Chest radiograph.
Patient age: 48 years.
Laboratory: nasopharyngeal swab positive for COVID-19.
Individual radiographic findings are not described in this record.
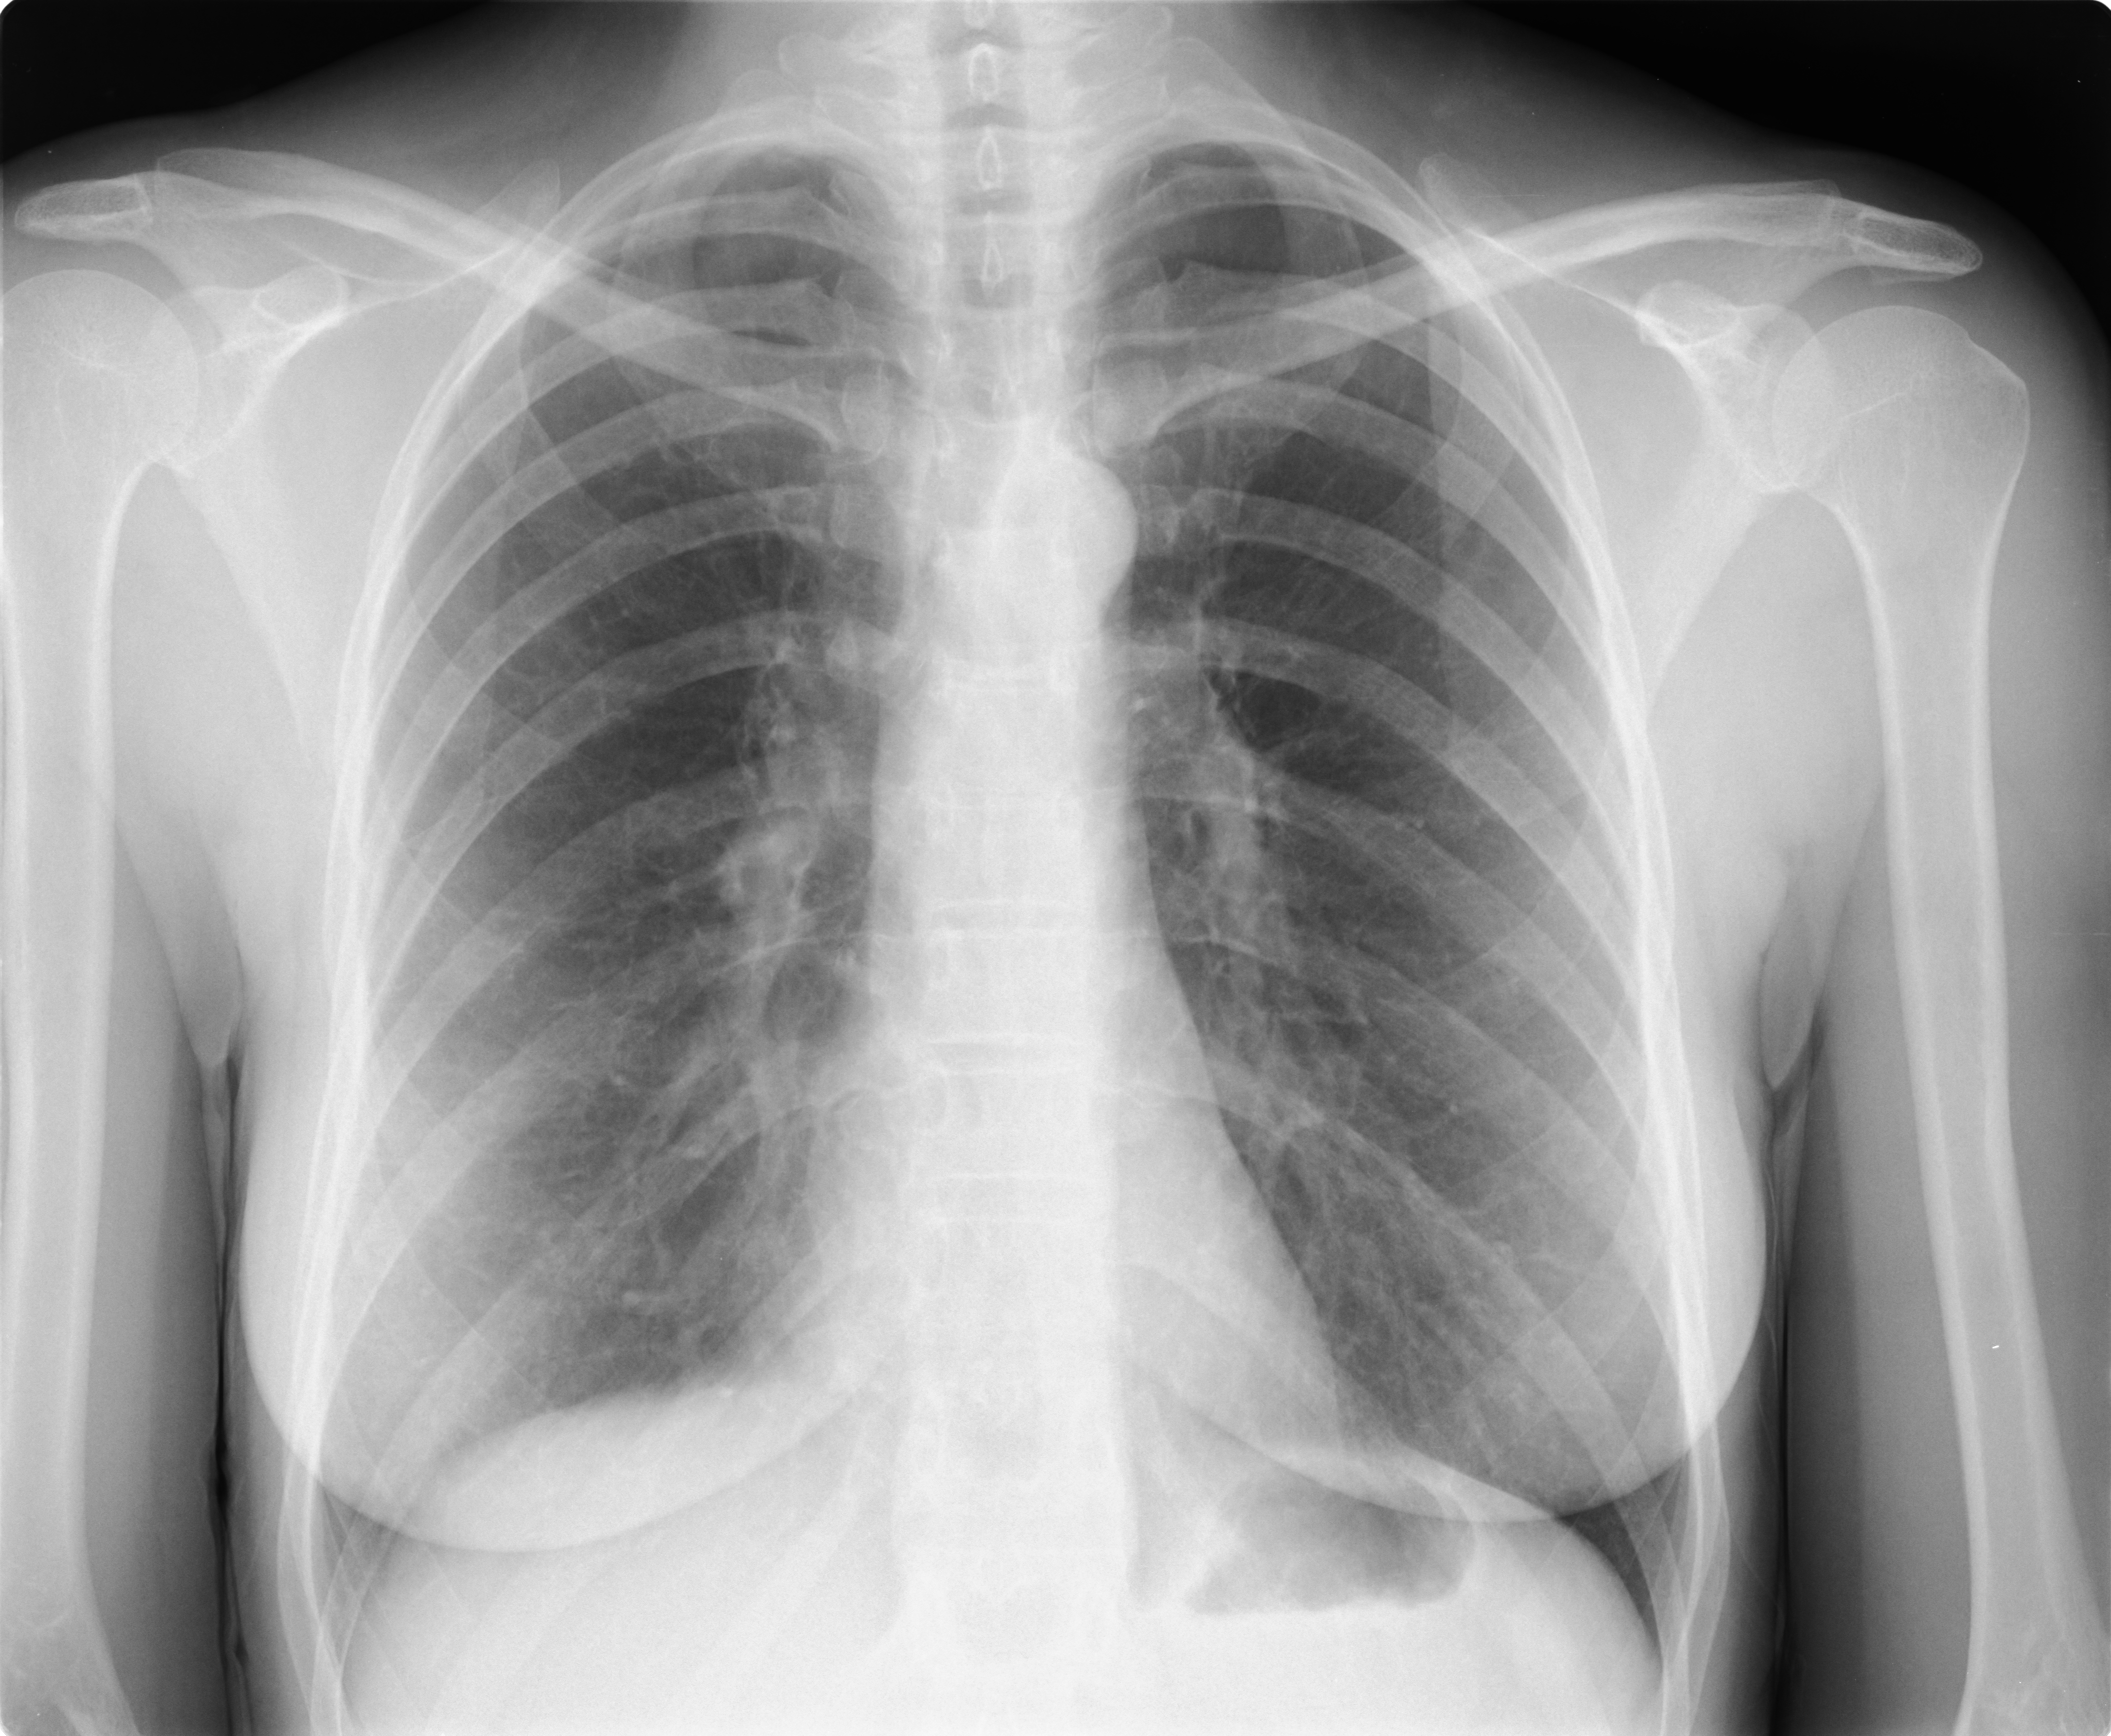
Radiologists recorded an abnormal finding.